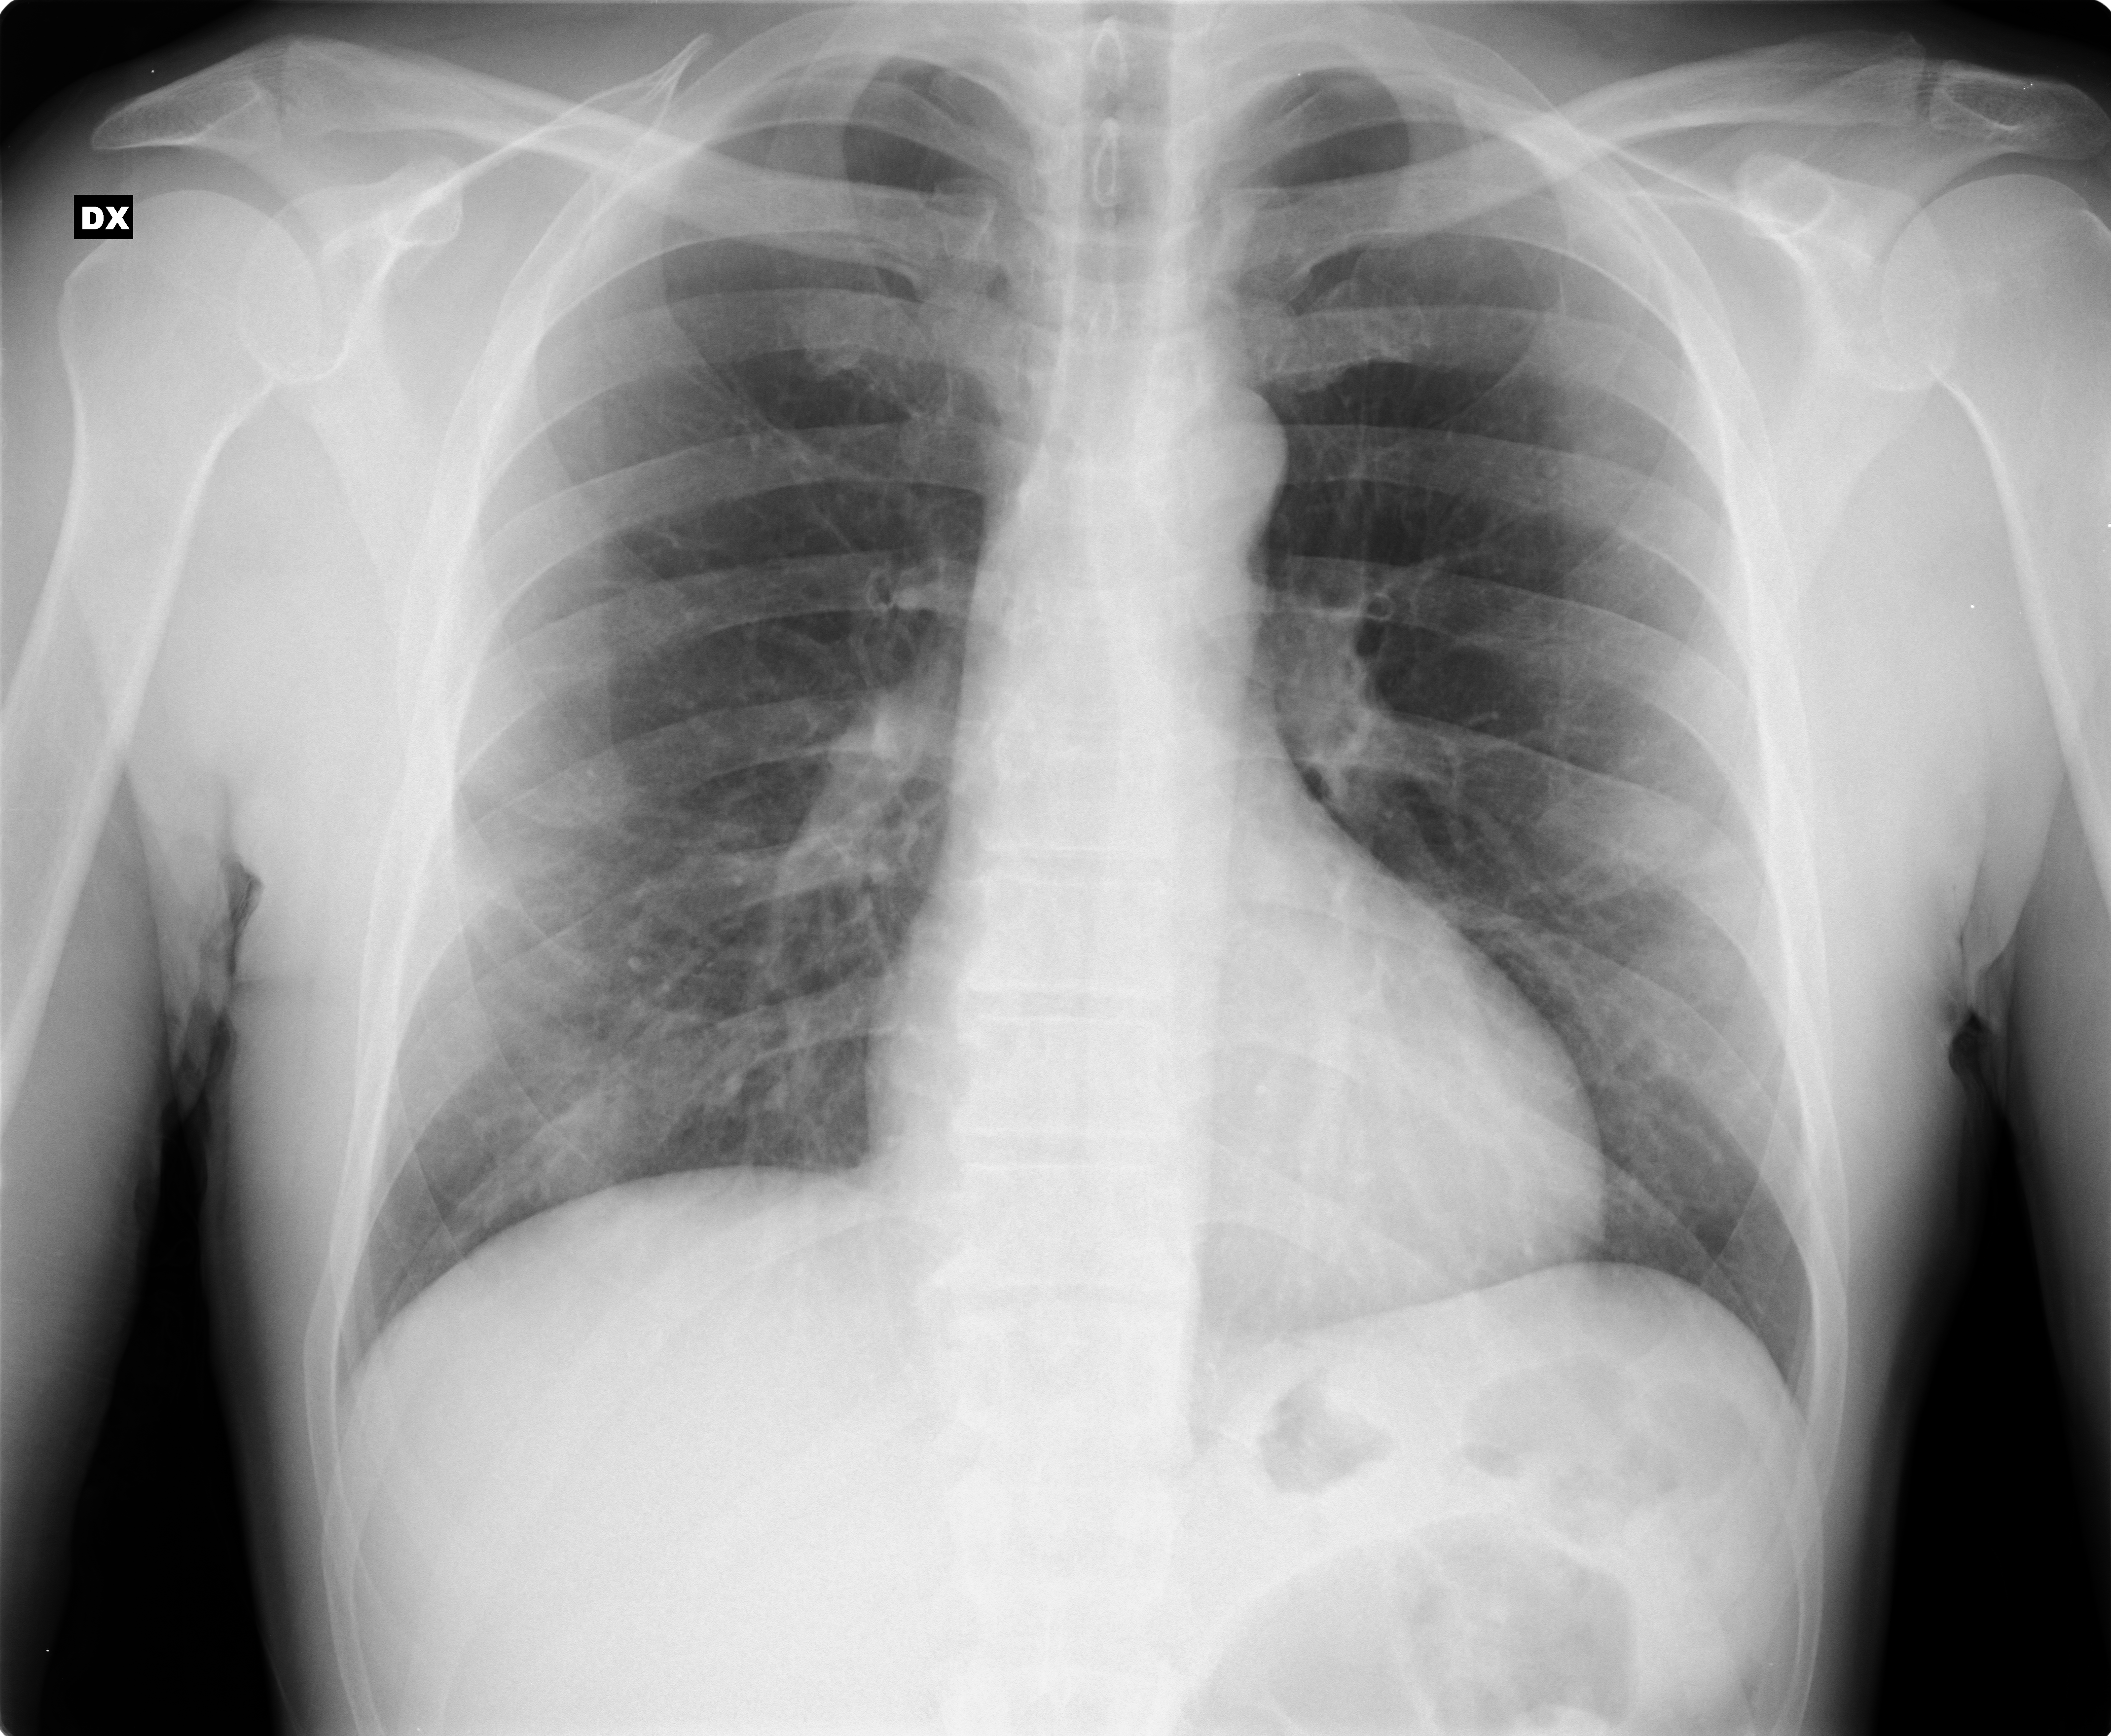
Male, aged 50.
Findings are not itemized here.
Examination: chest radiograph.
A nasopharyngeal swab confirmed SARS-CoV-2 infection in this patient.
On radiologist review, at least one radiological finding was present.